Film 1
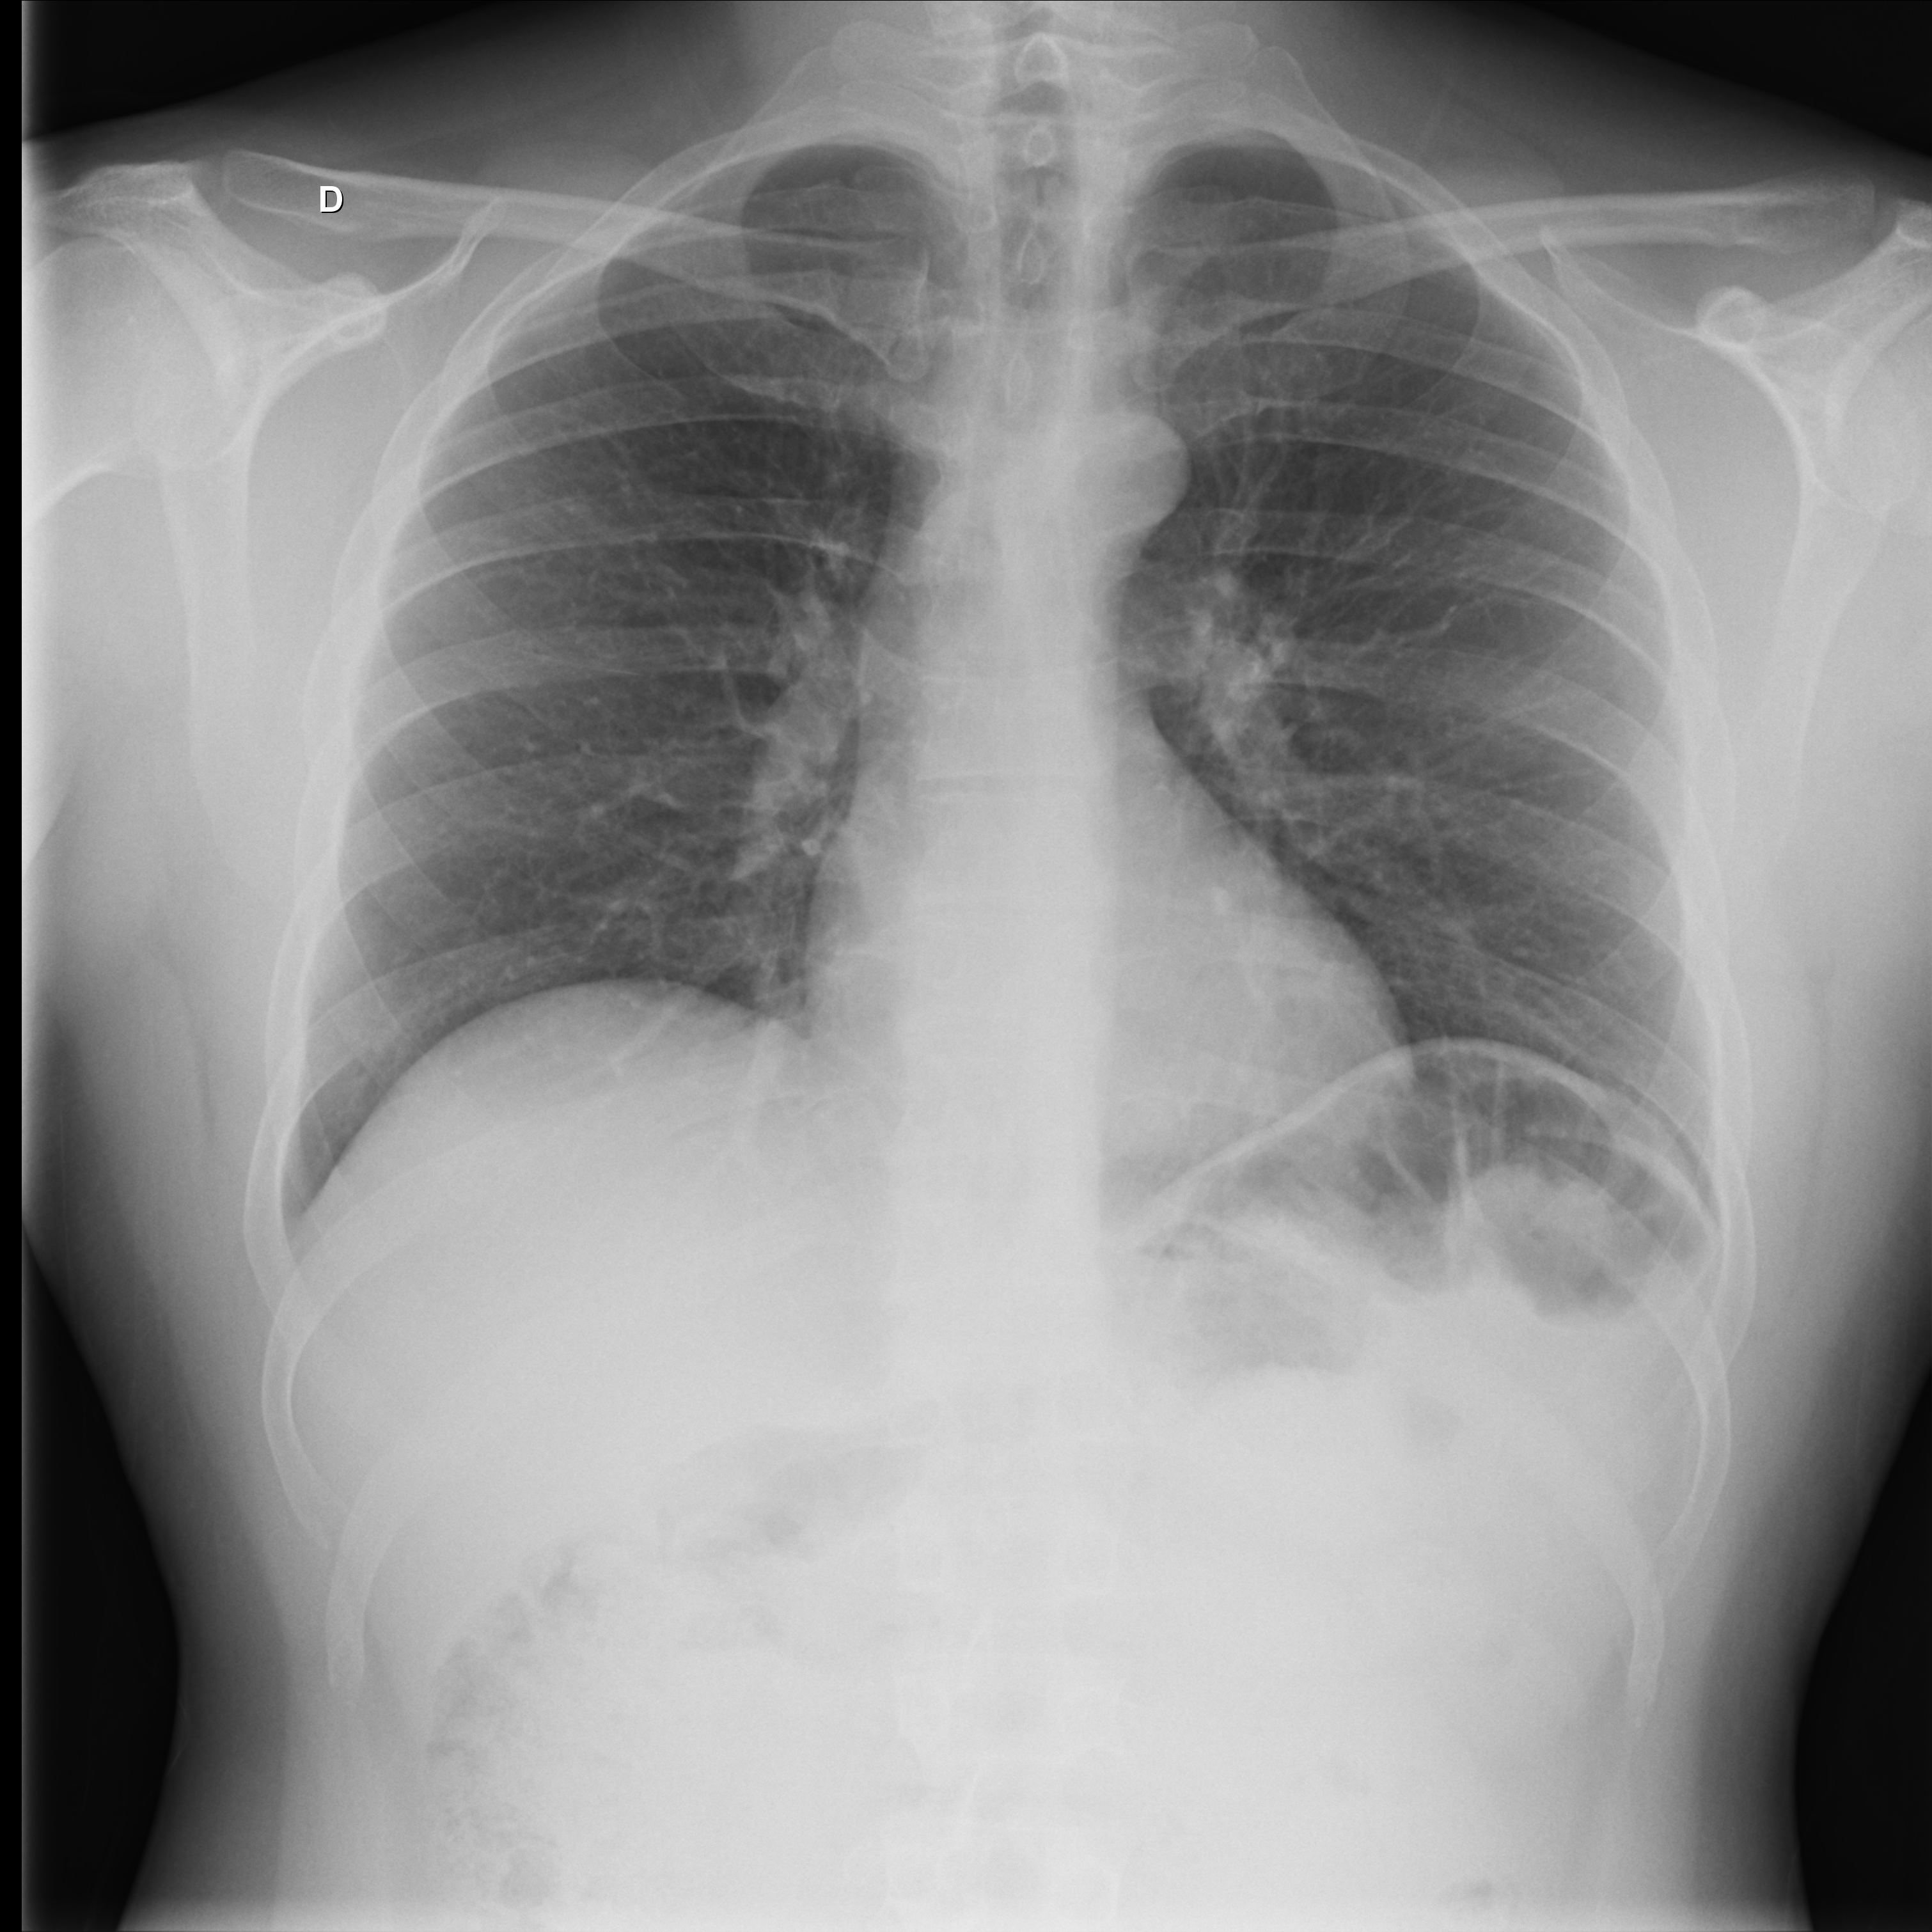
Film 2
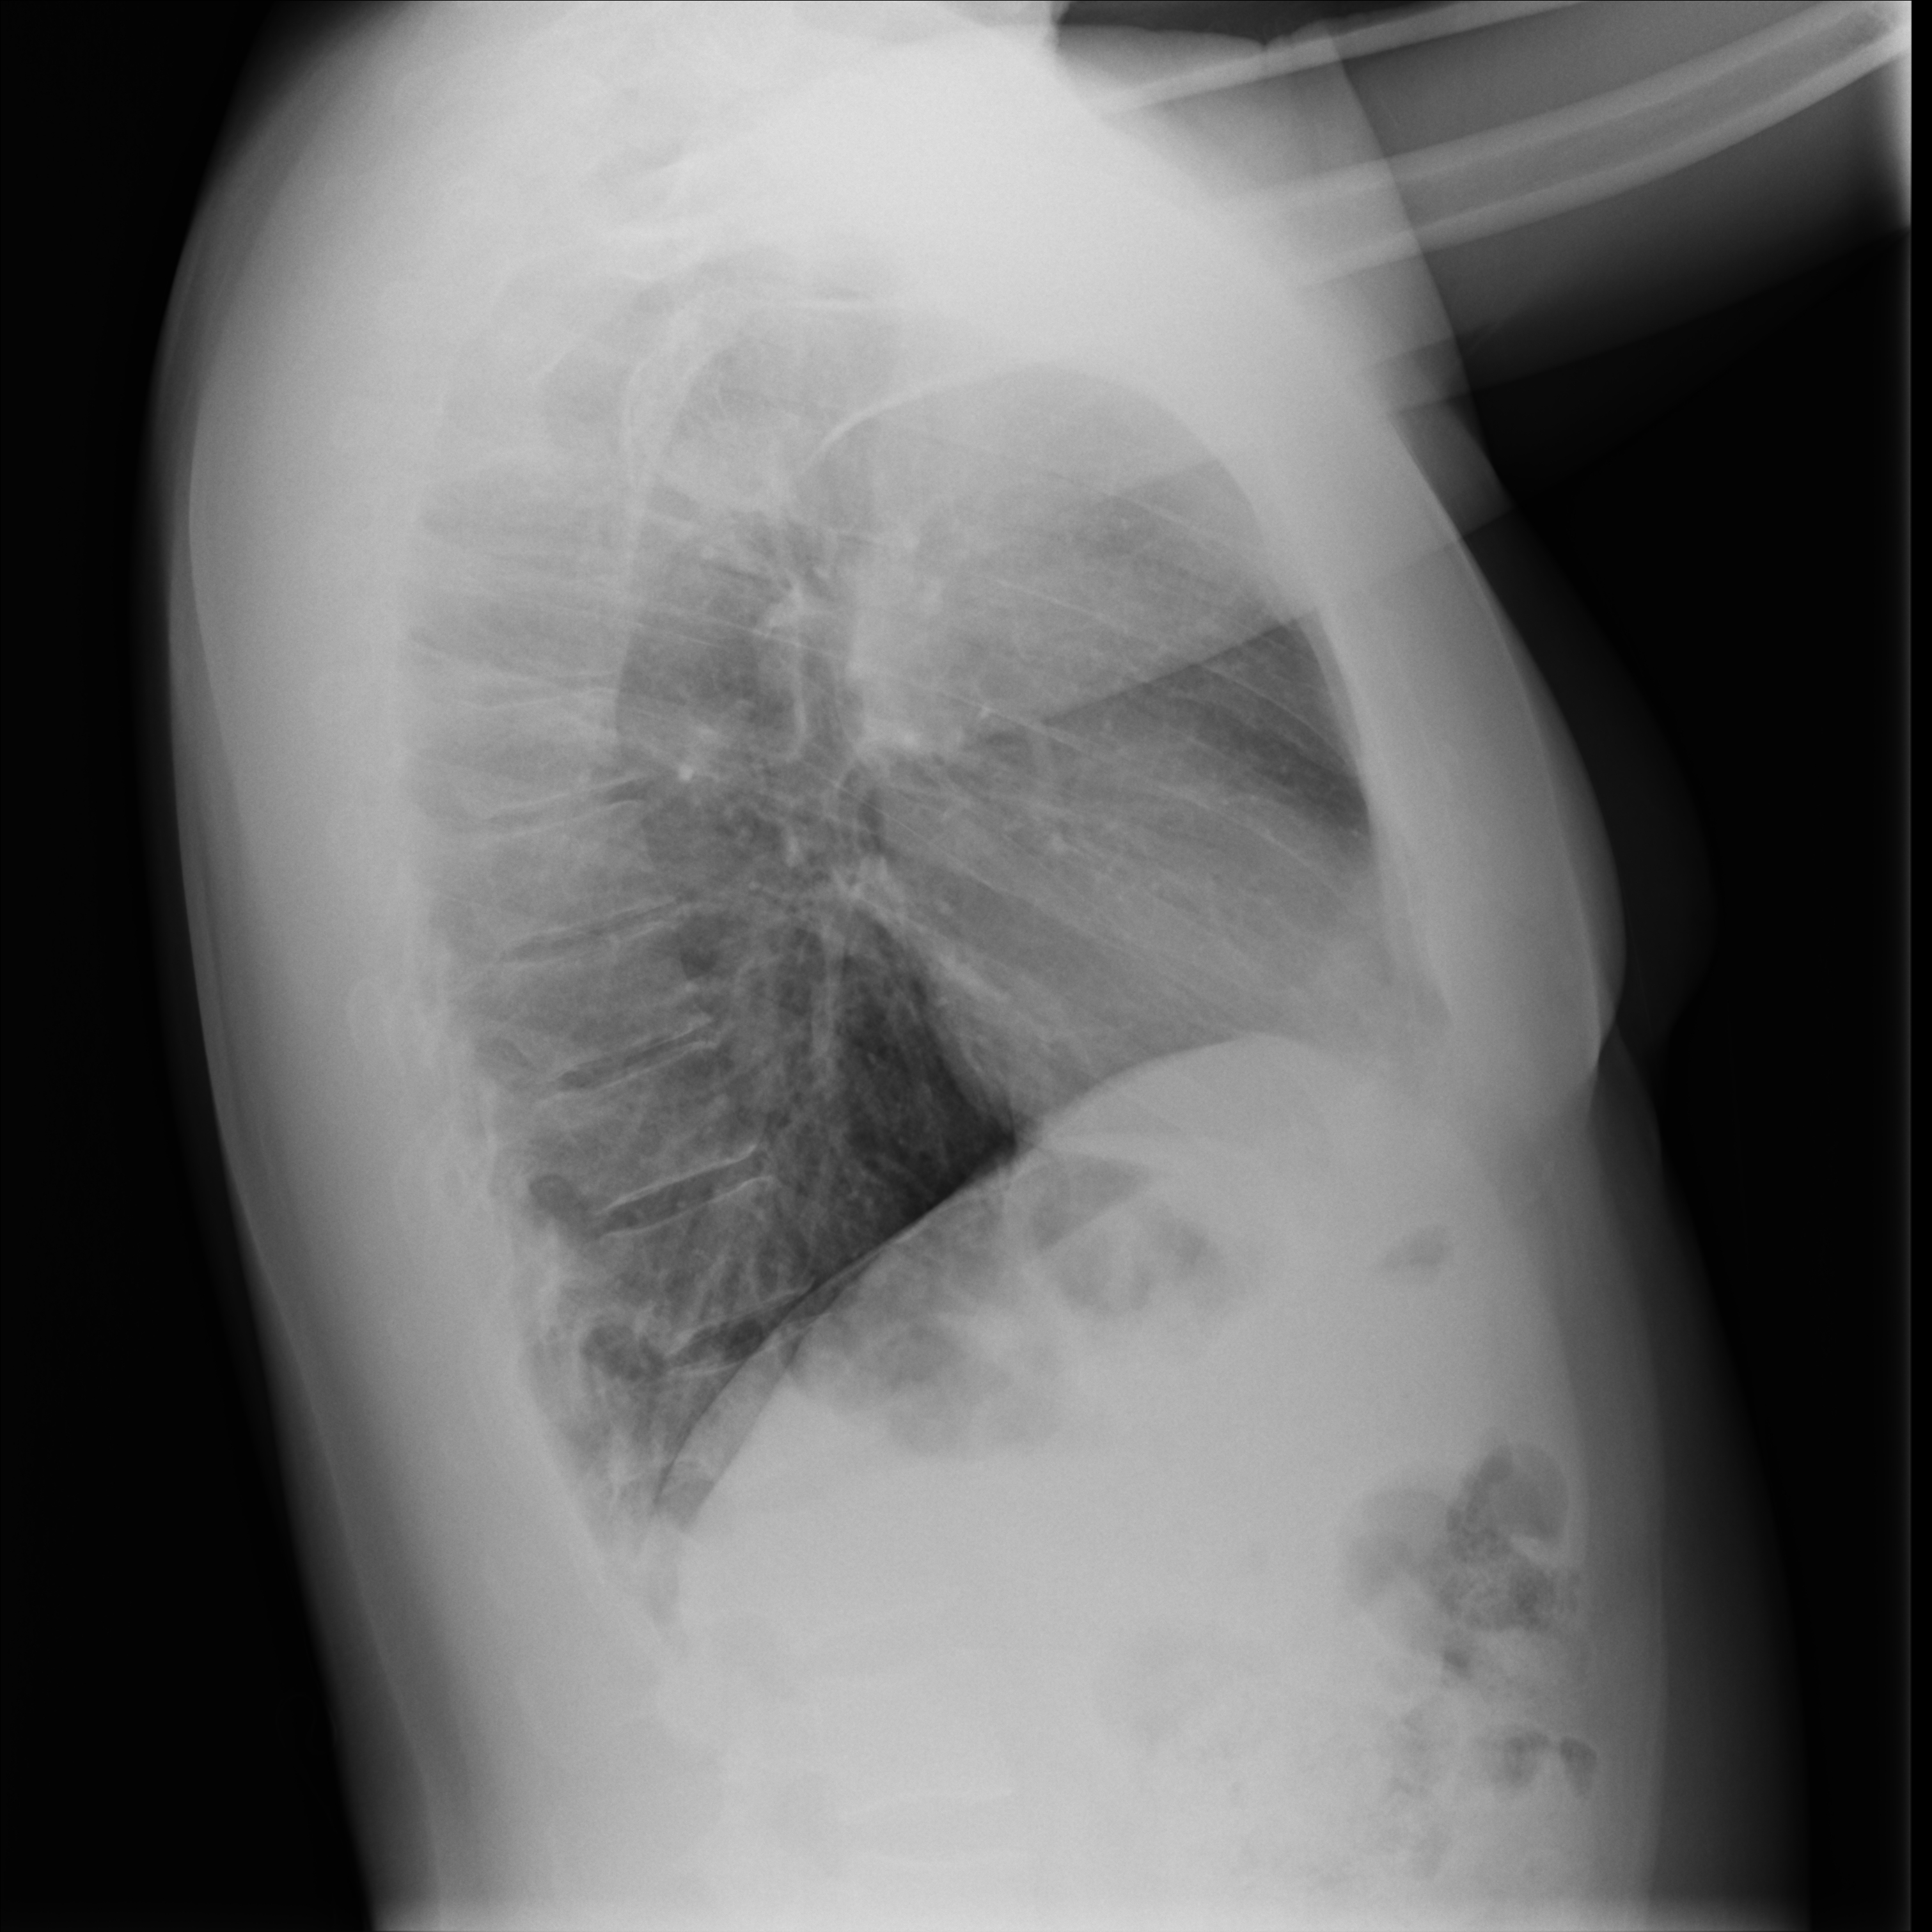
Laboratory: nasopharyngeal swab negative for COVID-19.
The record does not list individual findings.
Examination: chest radiography. Views: PA (Film 1), lateral (Film 2).
No apparent lung pathology was recorded.